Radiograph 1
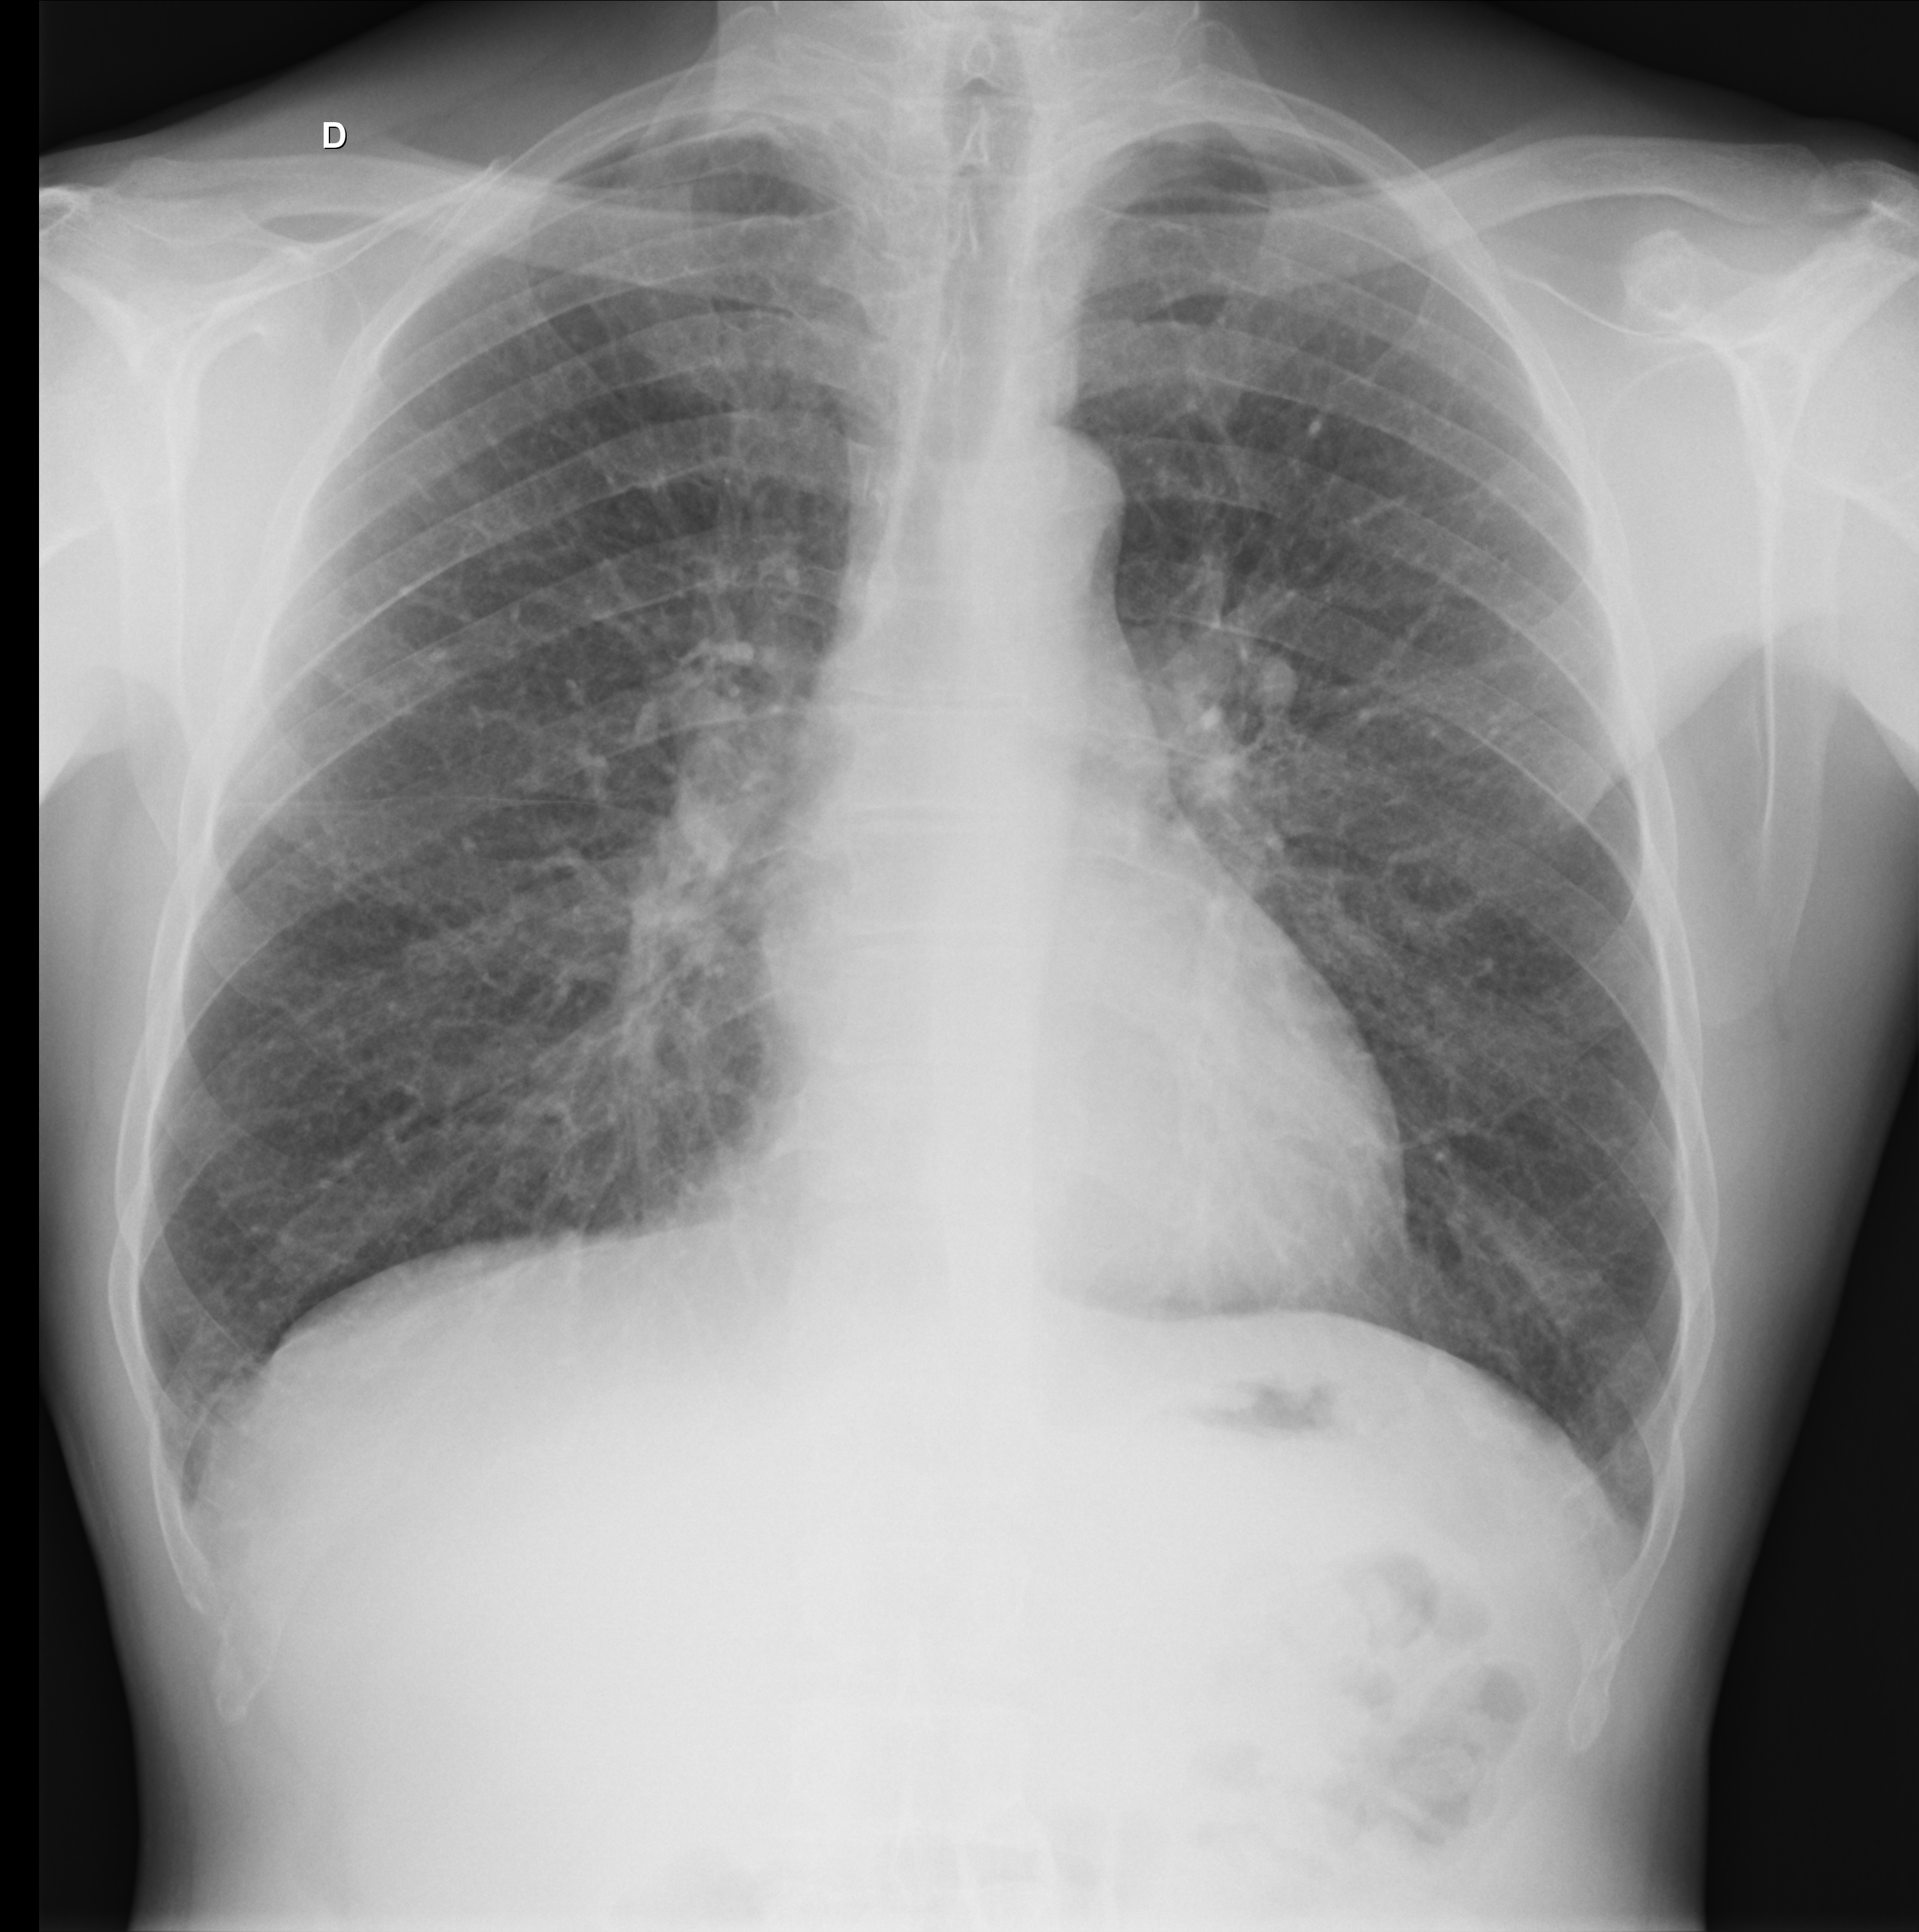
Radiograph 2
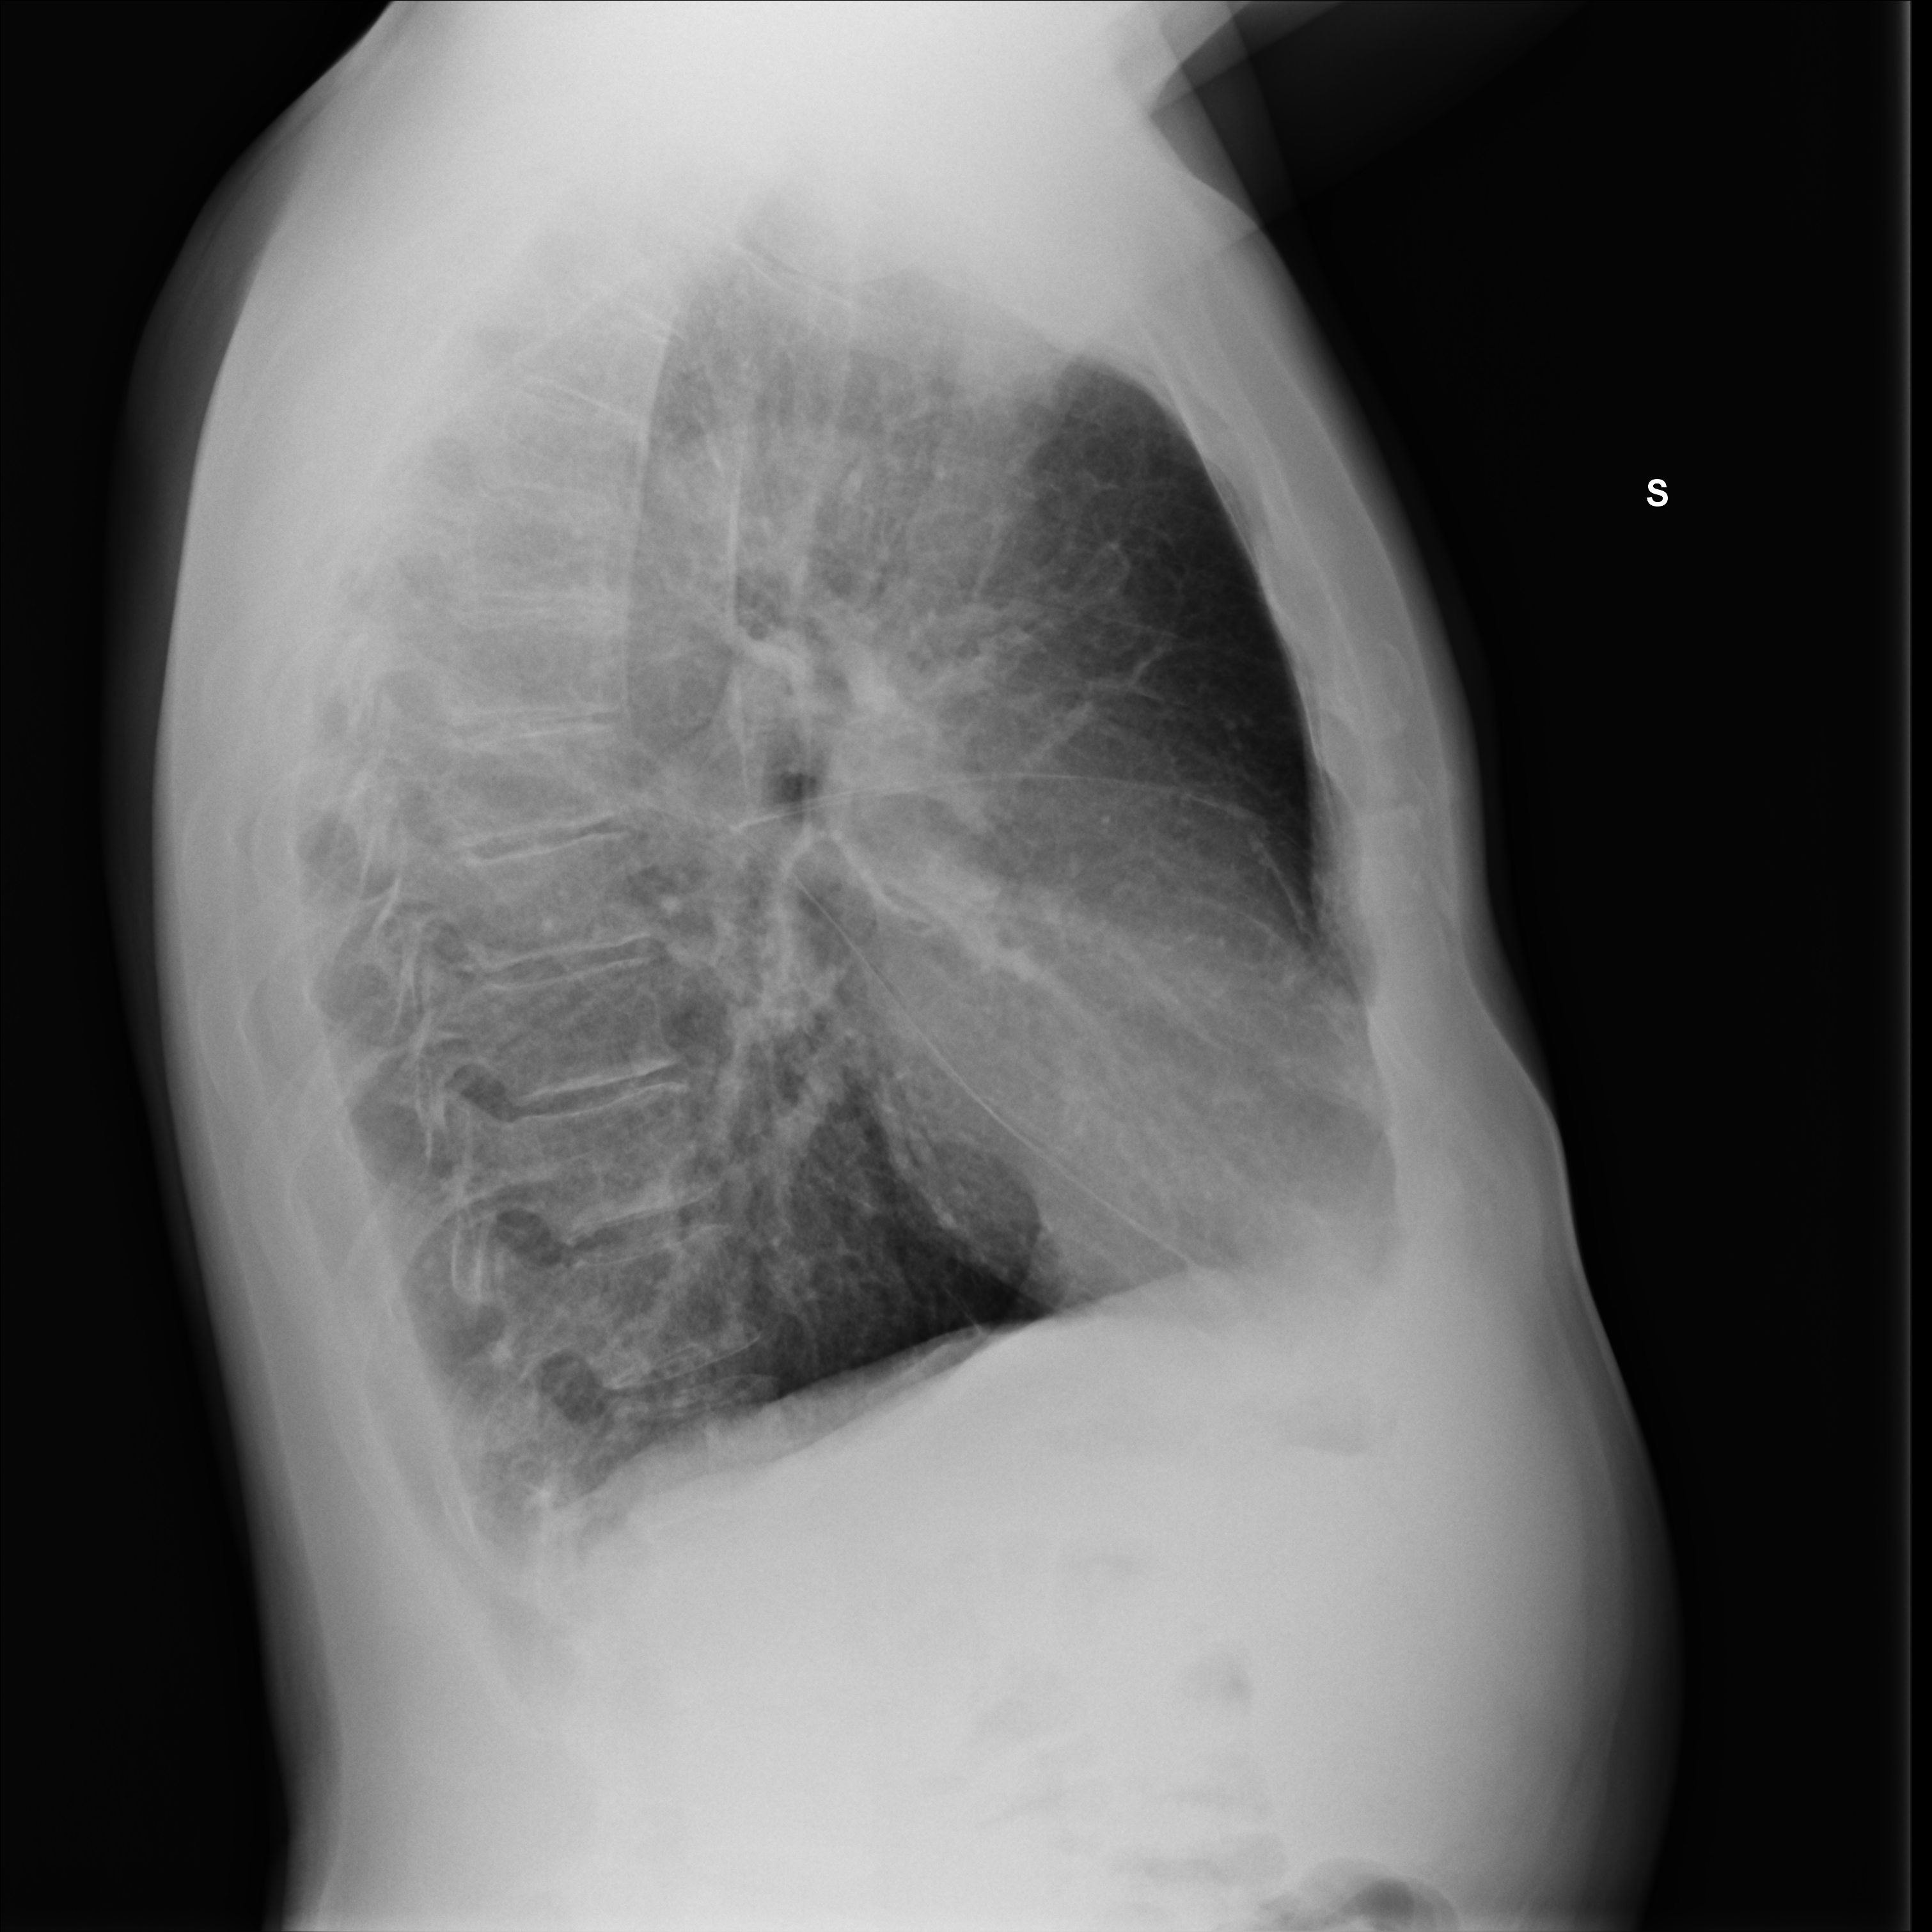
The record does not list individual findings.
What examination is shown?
Examination: chest radiography. Views: PA (Radiograph 1), lateral (Radiograph 2).
Laboratory testing of a nasopharyngeal swab was negative for SARS-CoV-2.
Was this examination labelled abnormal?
No. No apparent lung pathology was recorded.